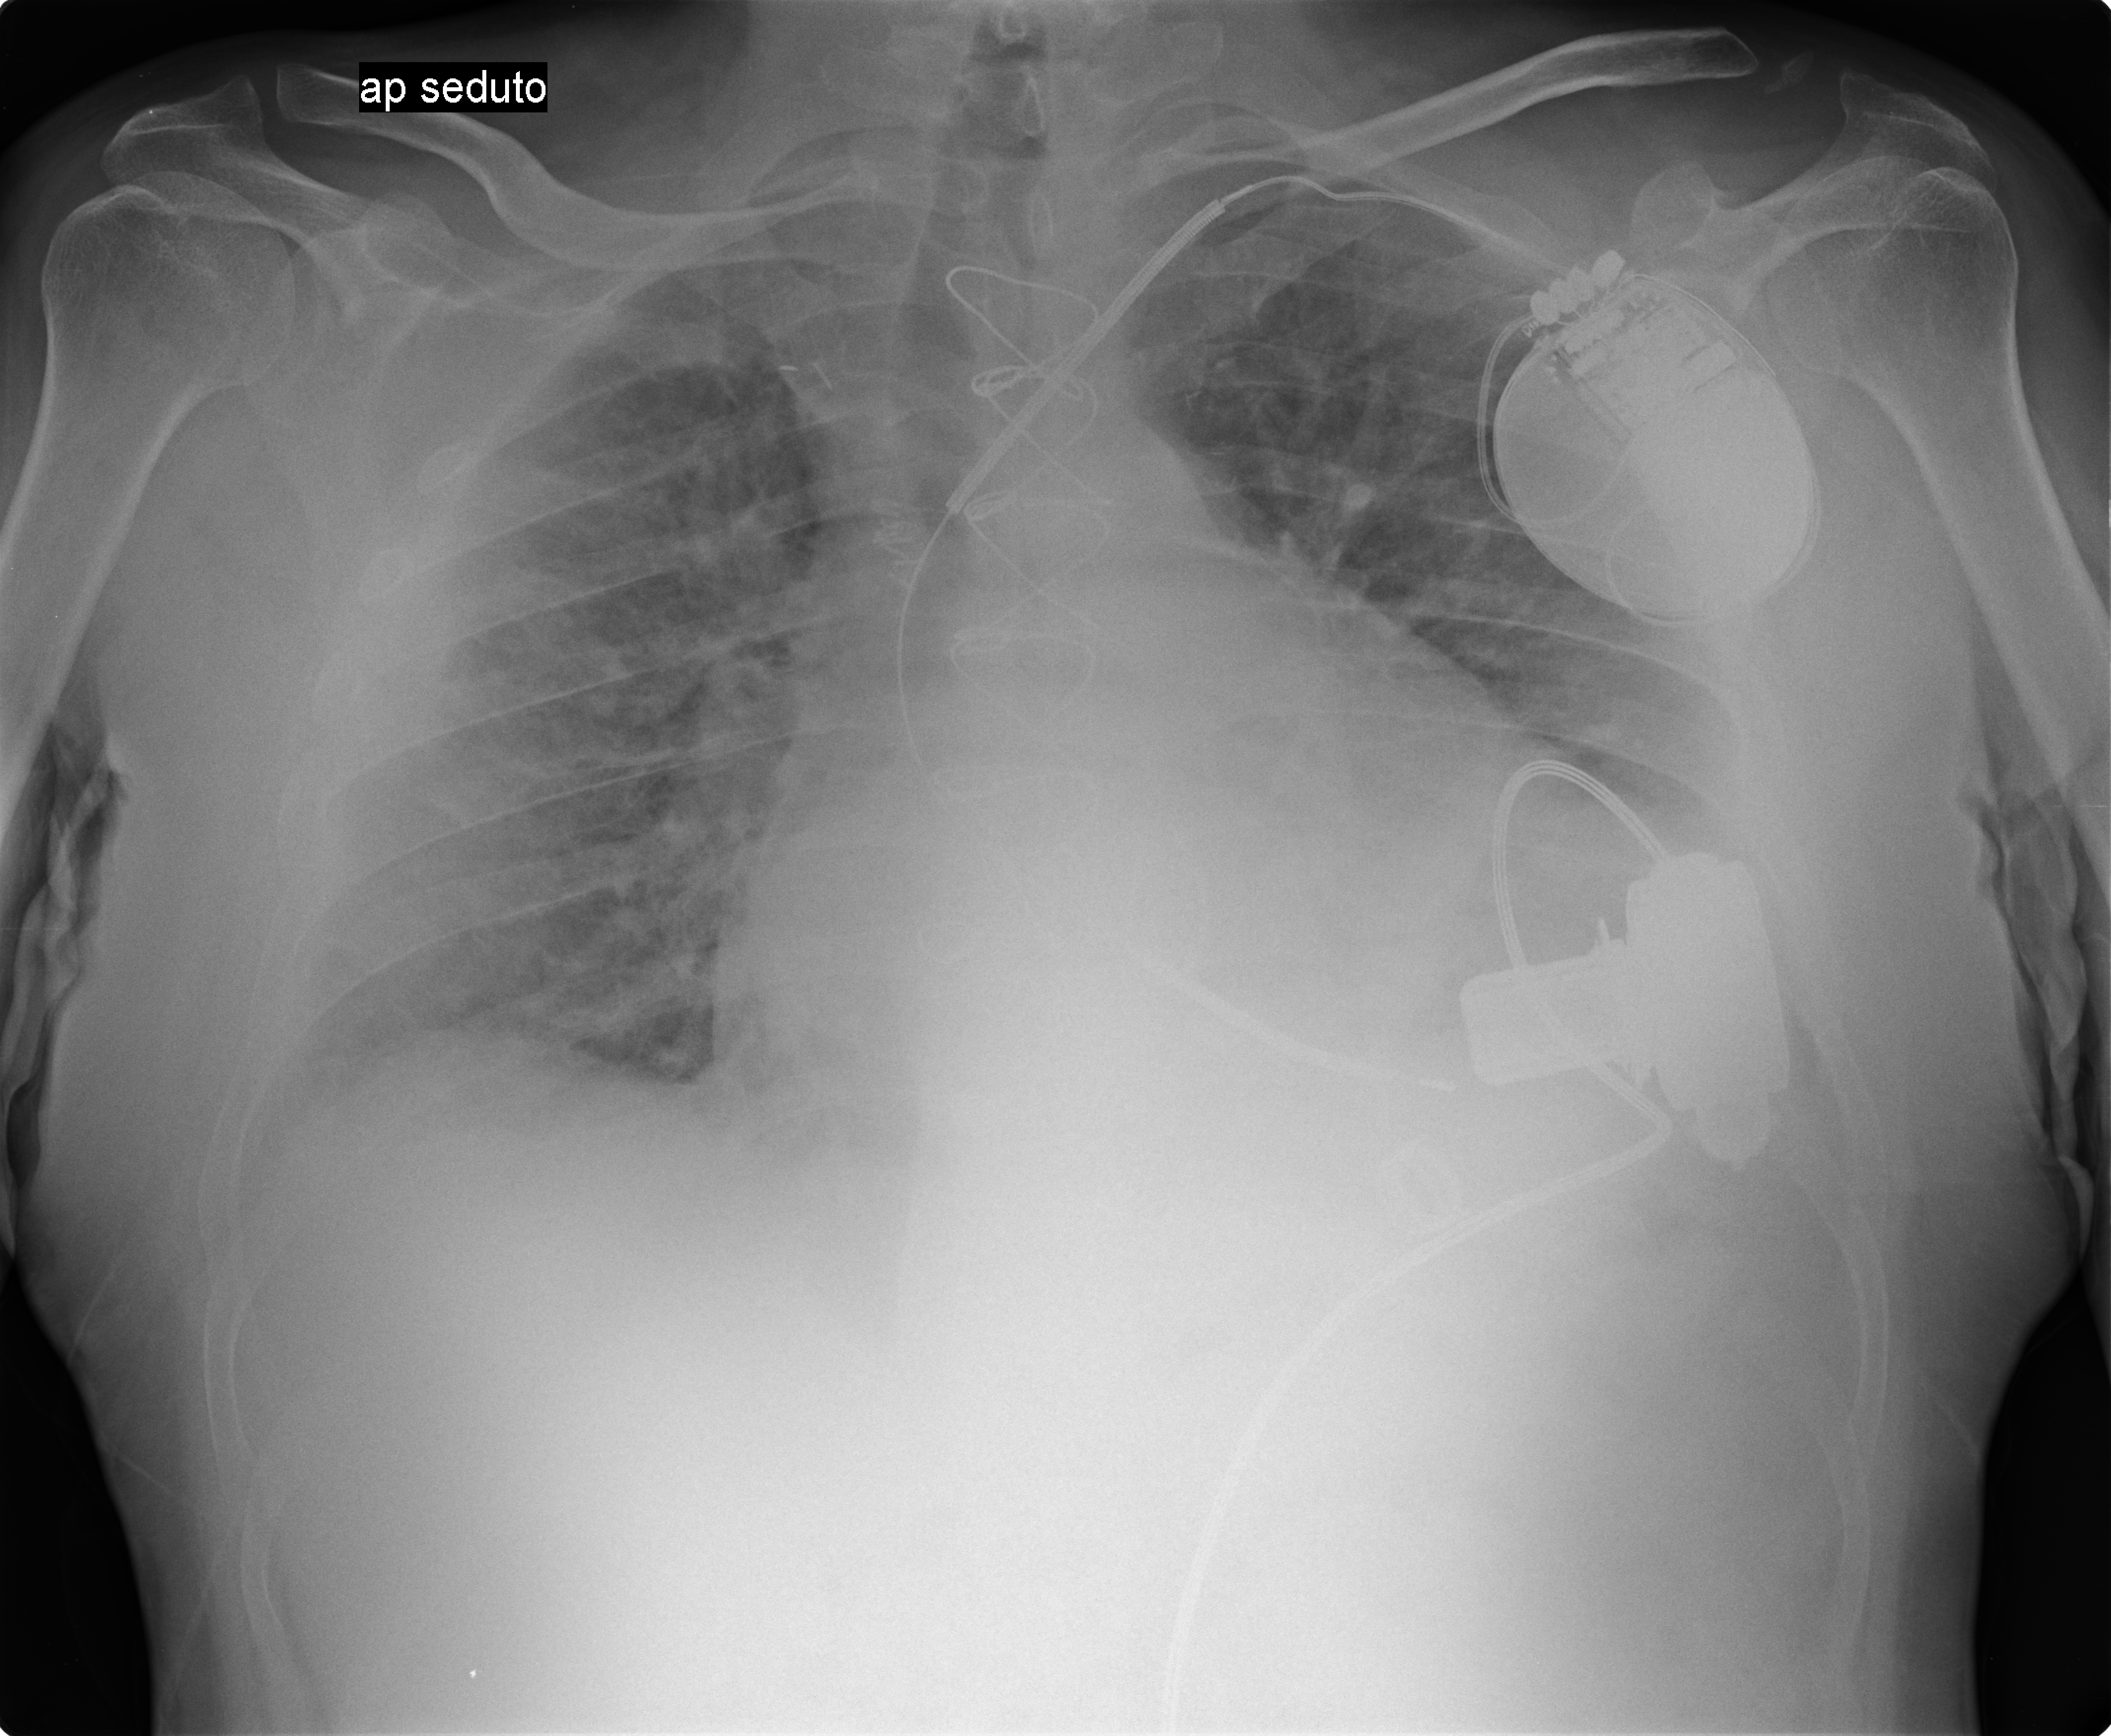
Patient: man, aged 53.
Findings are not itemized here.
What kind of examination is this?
Examination: chest radiograph.
Laboratory testing of a nasopharyngeal swab was negative for SARS-CoV-2.